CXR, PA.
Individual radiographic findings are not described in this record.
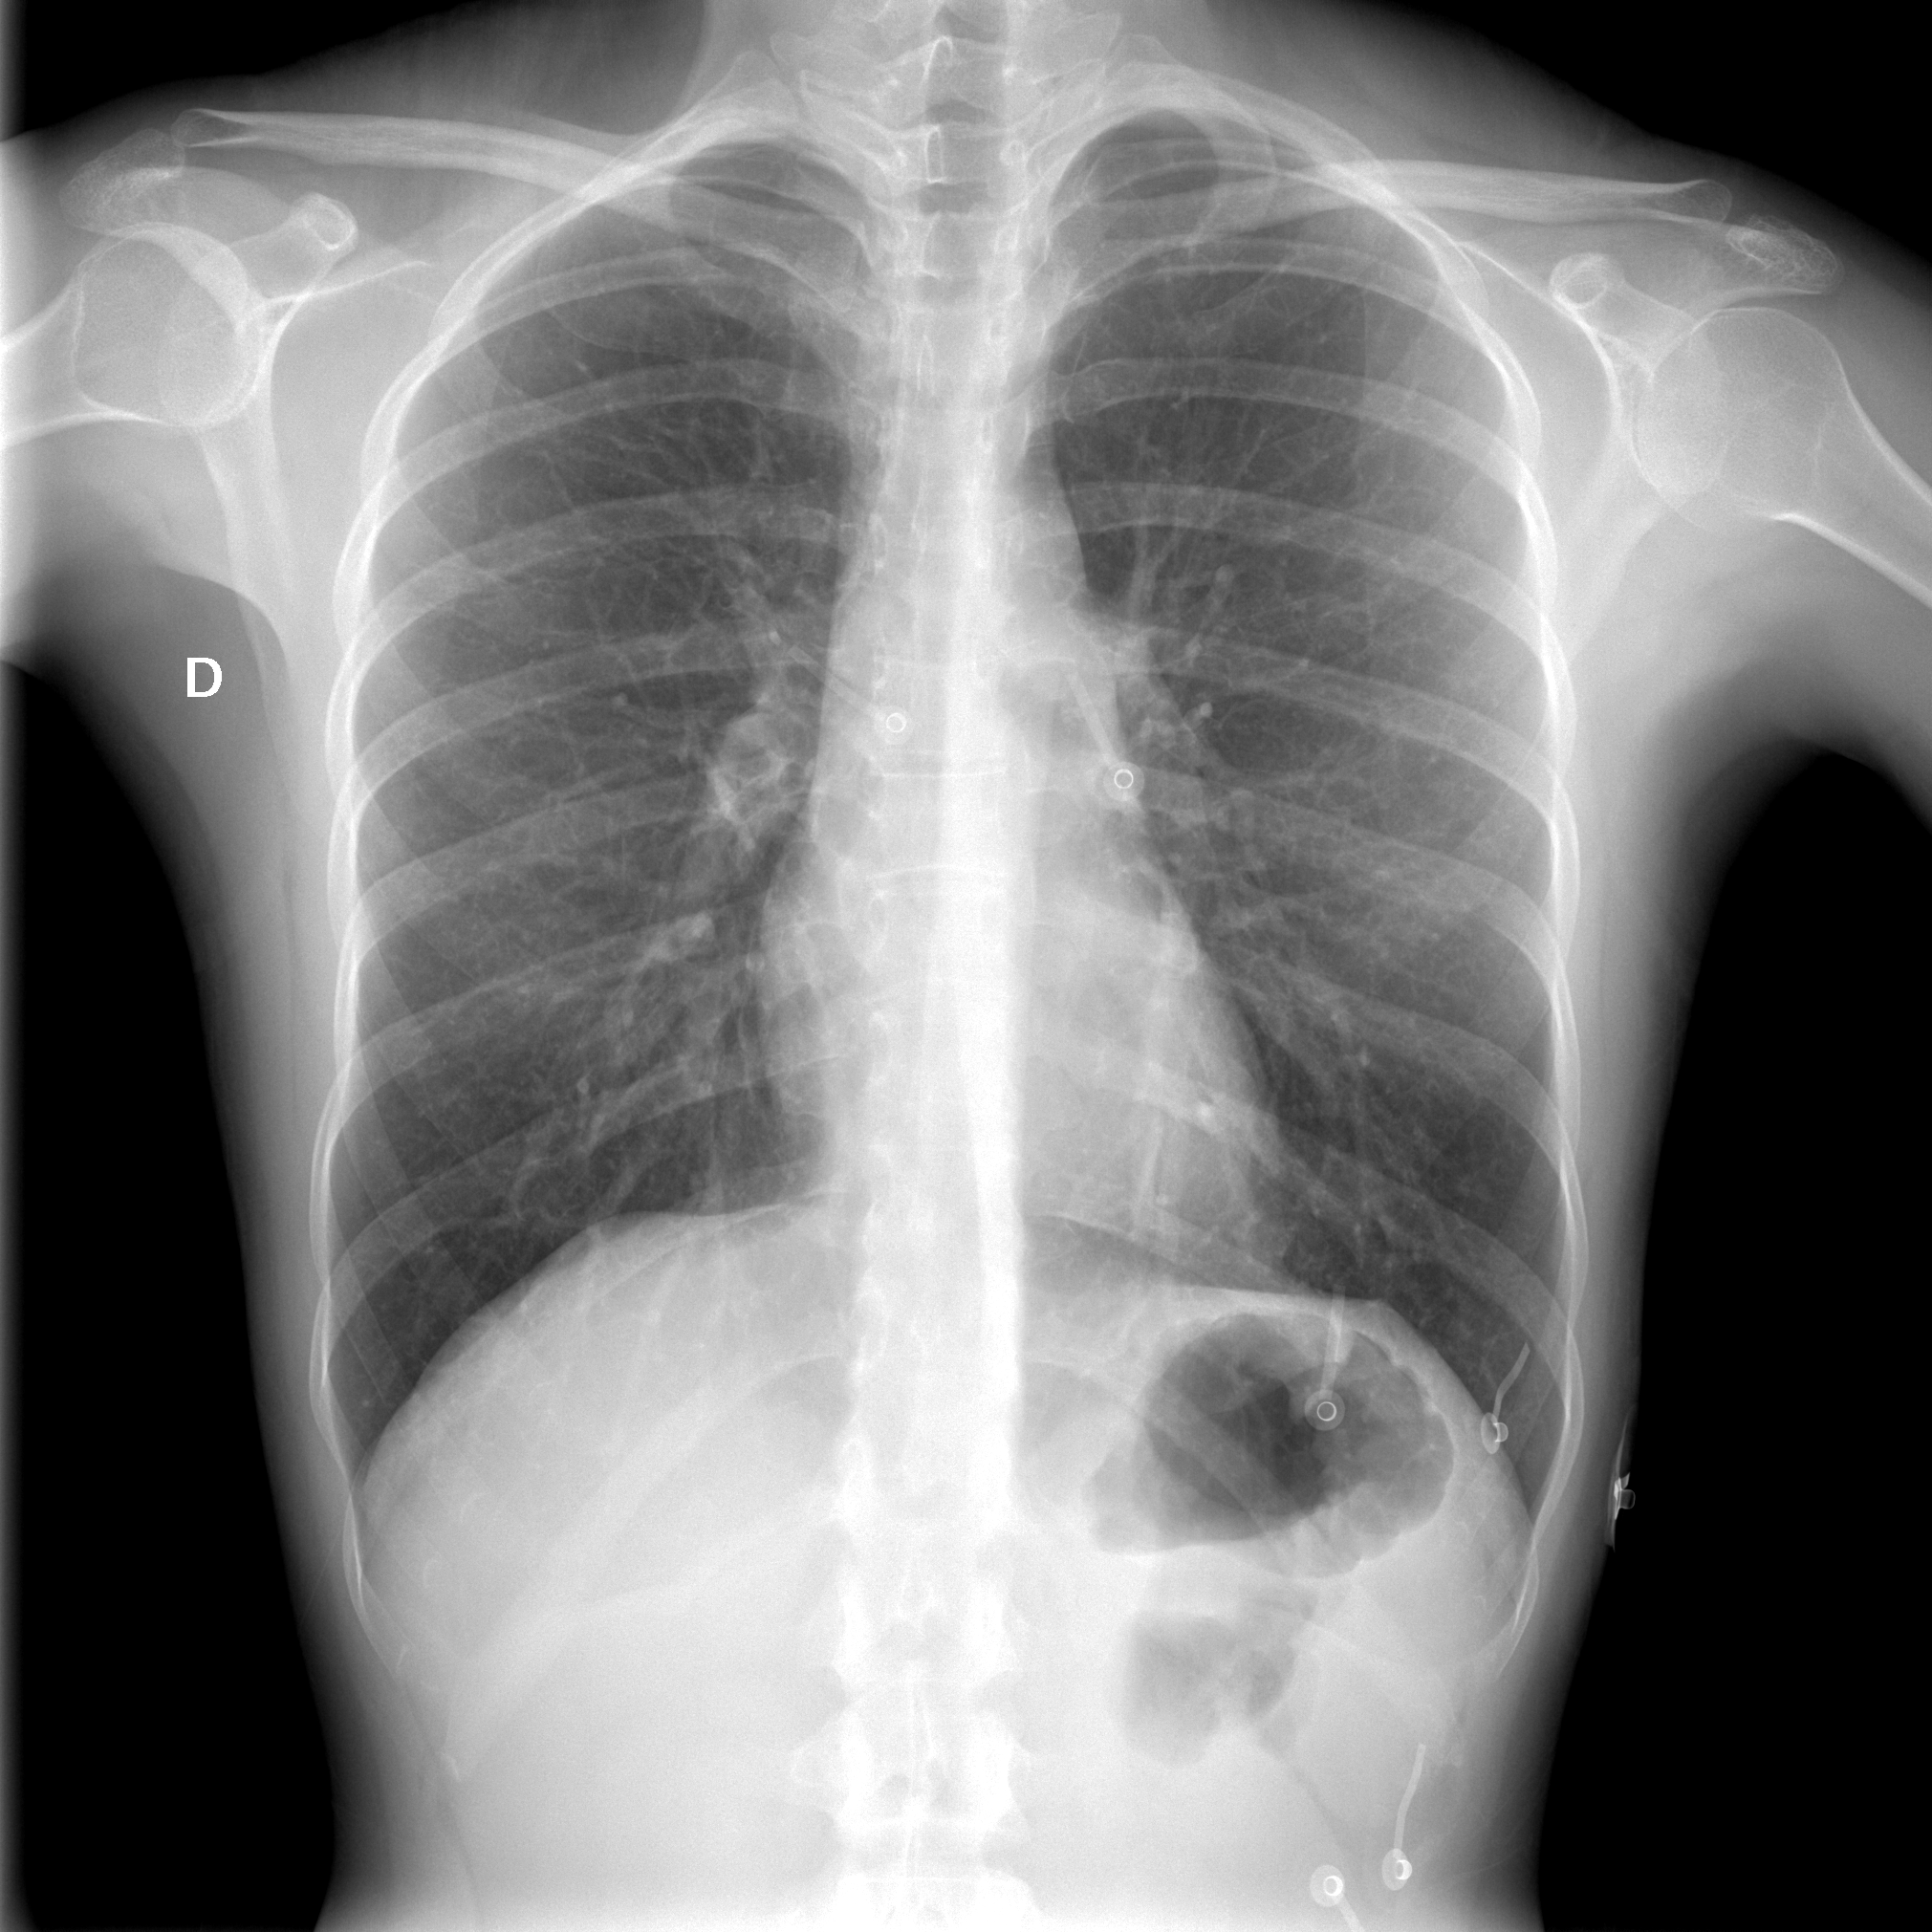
The patient's COVID-19 swab test came back negative.
No apparent lung abnormality was recorded.